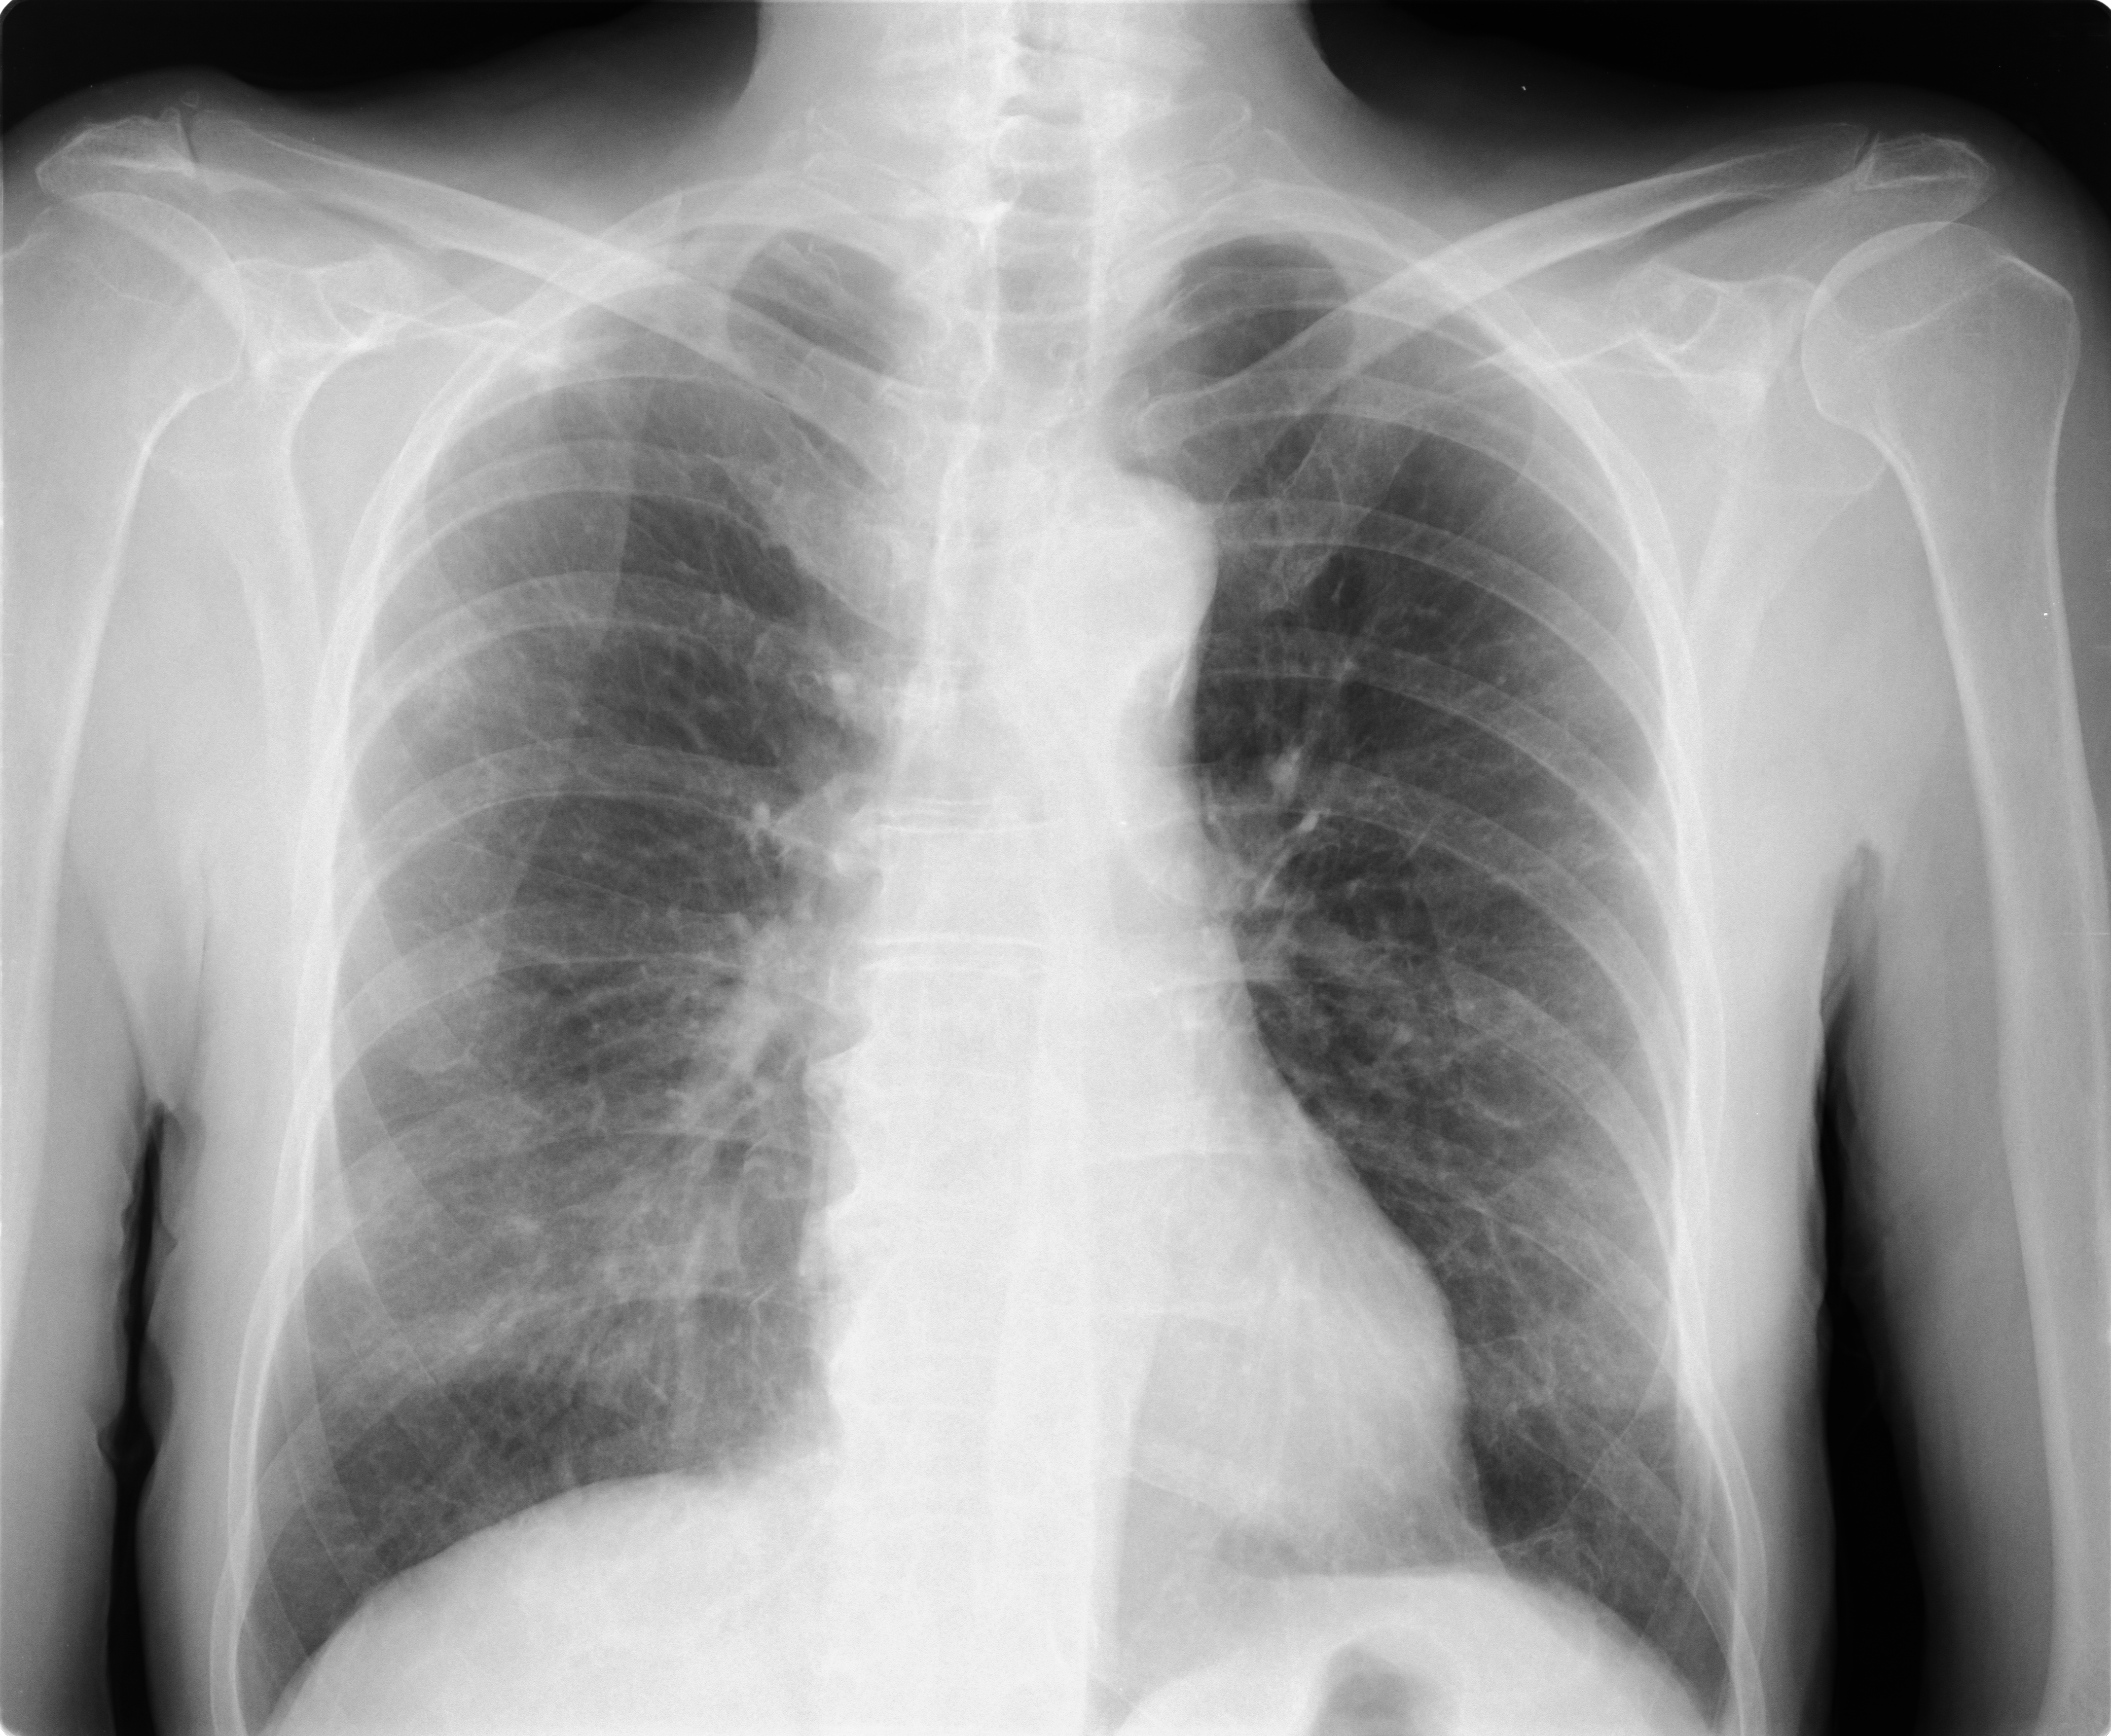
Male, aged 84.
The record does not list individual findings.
Chest X-ray.
SARS-CoV-2 swab:
Positive (virus detected).
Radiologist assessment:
Radiological finding recorded.